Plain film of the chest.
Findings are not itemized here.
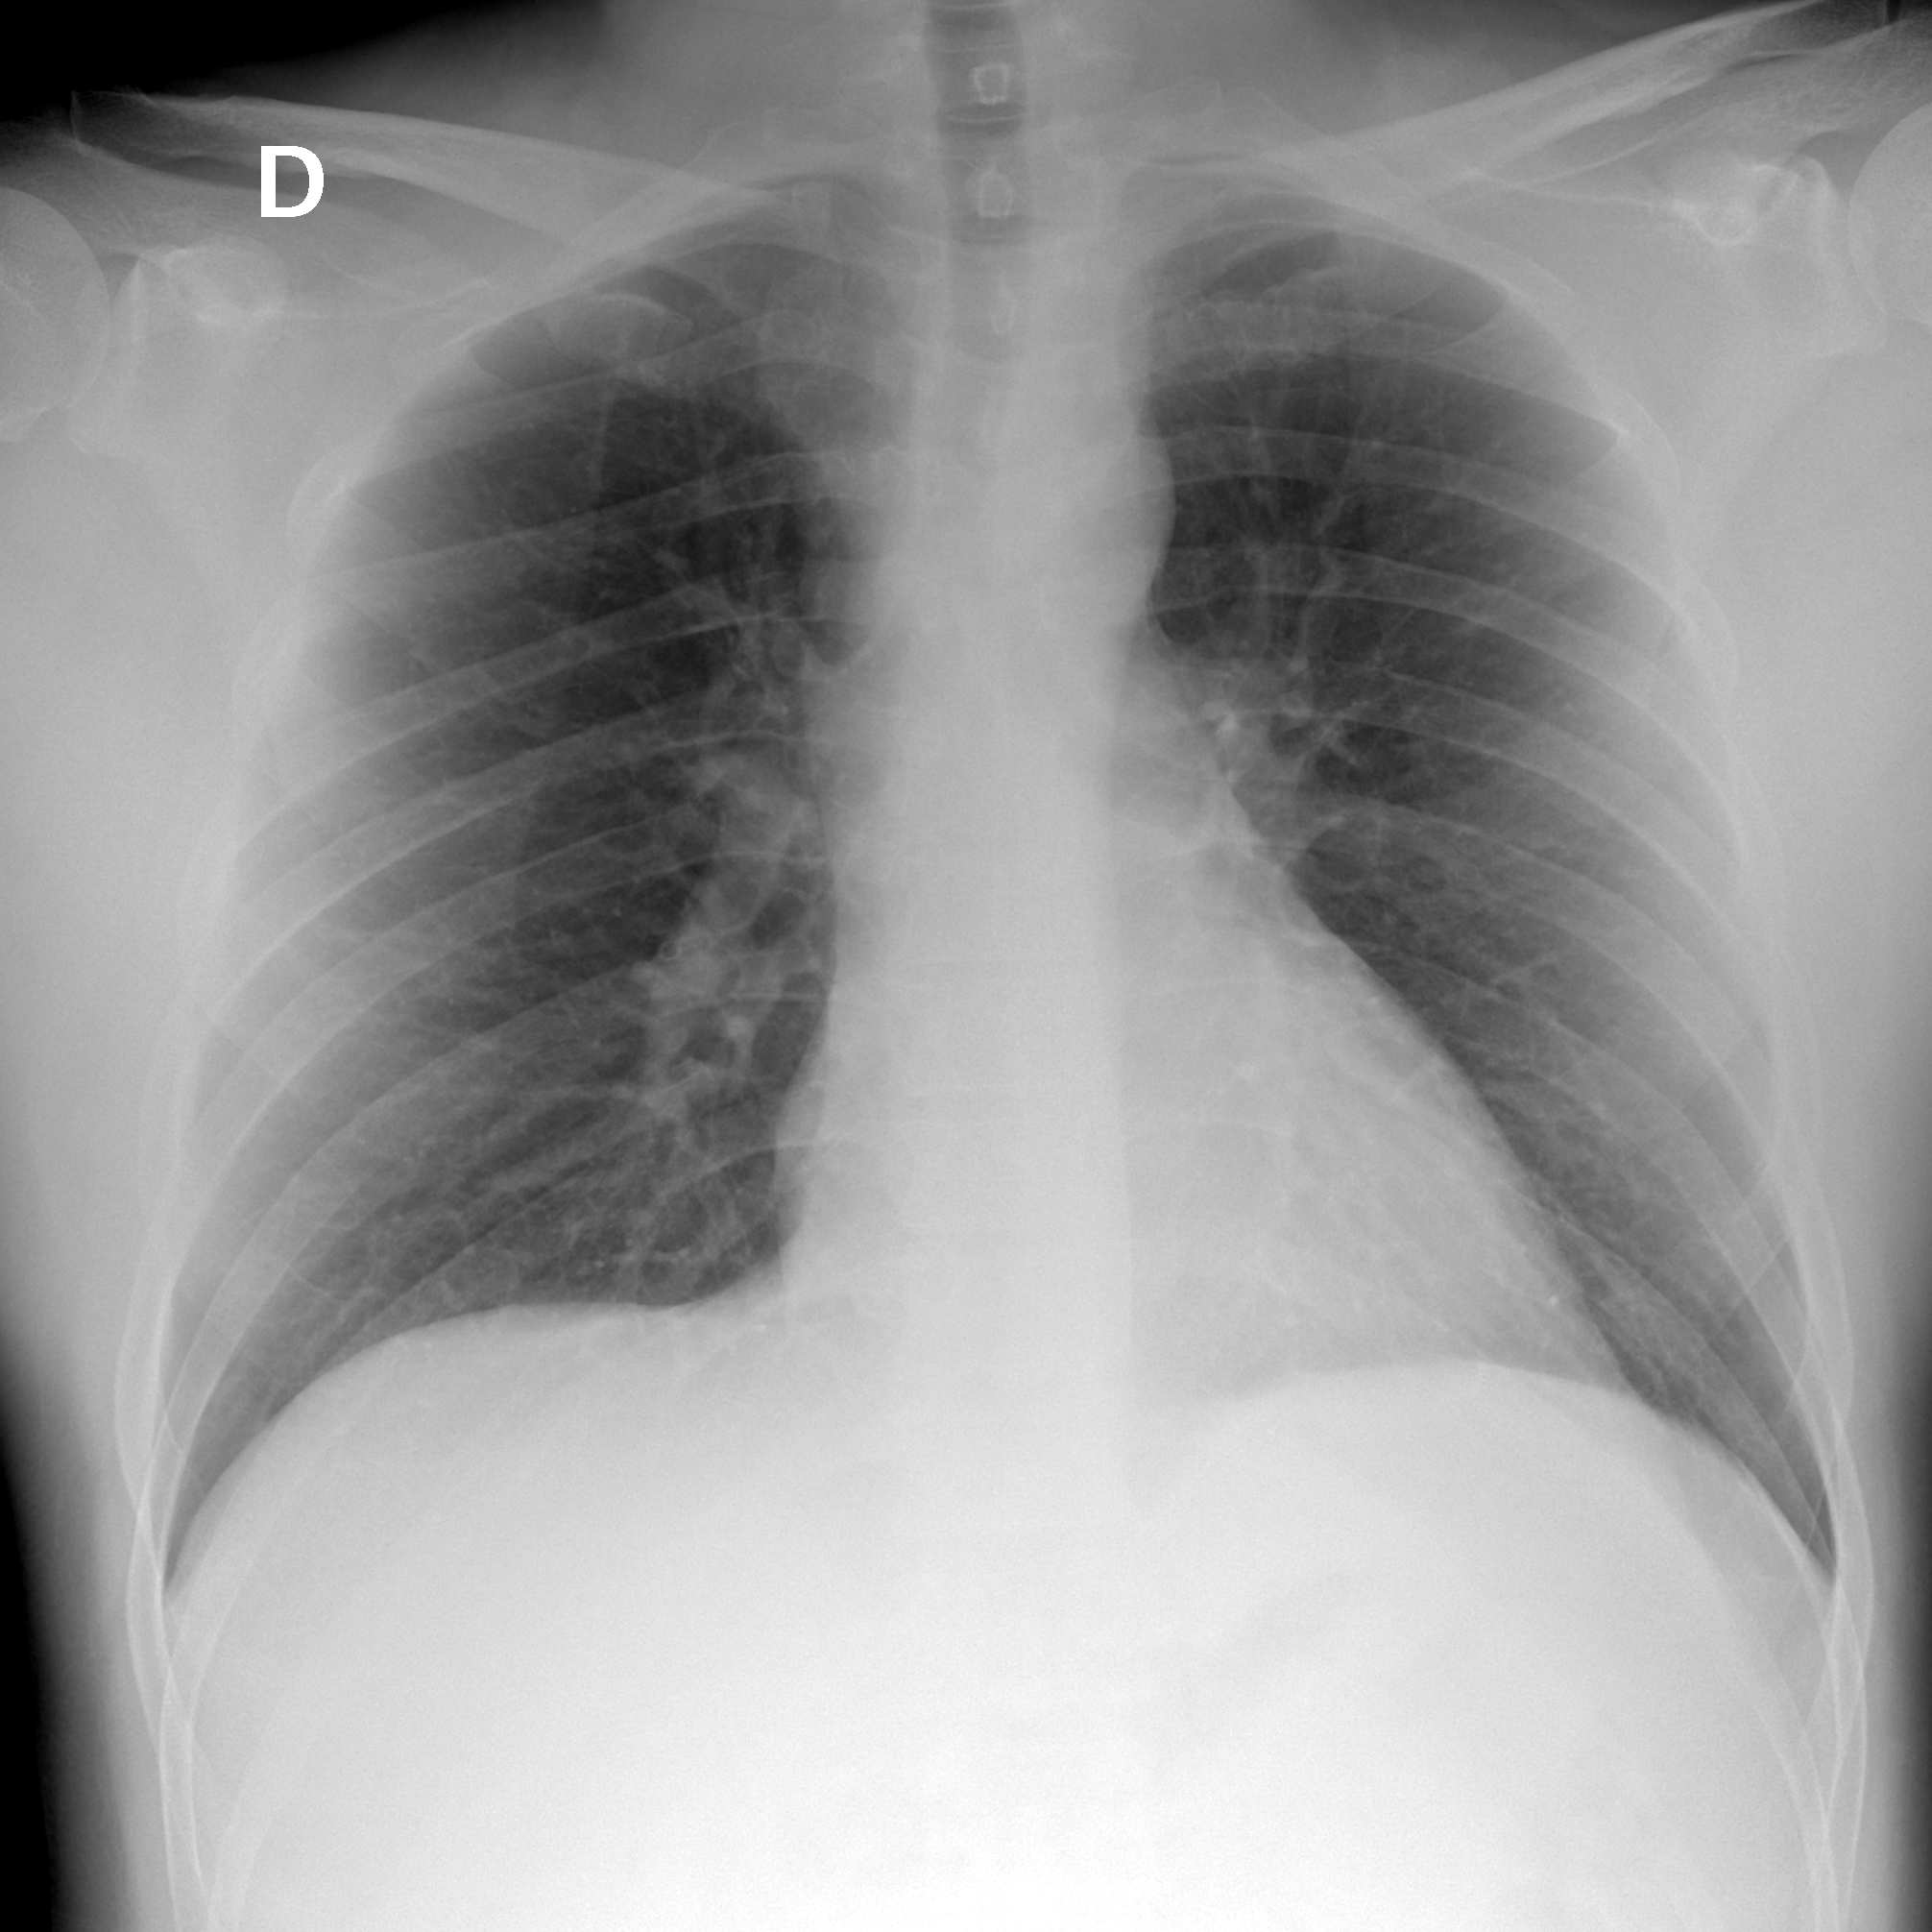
Laboratory testing of a nasopharyngeal swab was positive for SARS-CoV-2.